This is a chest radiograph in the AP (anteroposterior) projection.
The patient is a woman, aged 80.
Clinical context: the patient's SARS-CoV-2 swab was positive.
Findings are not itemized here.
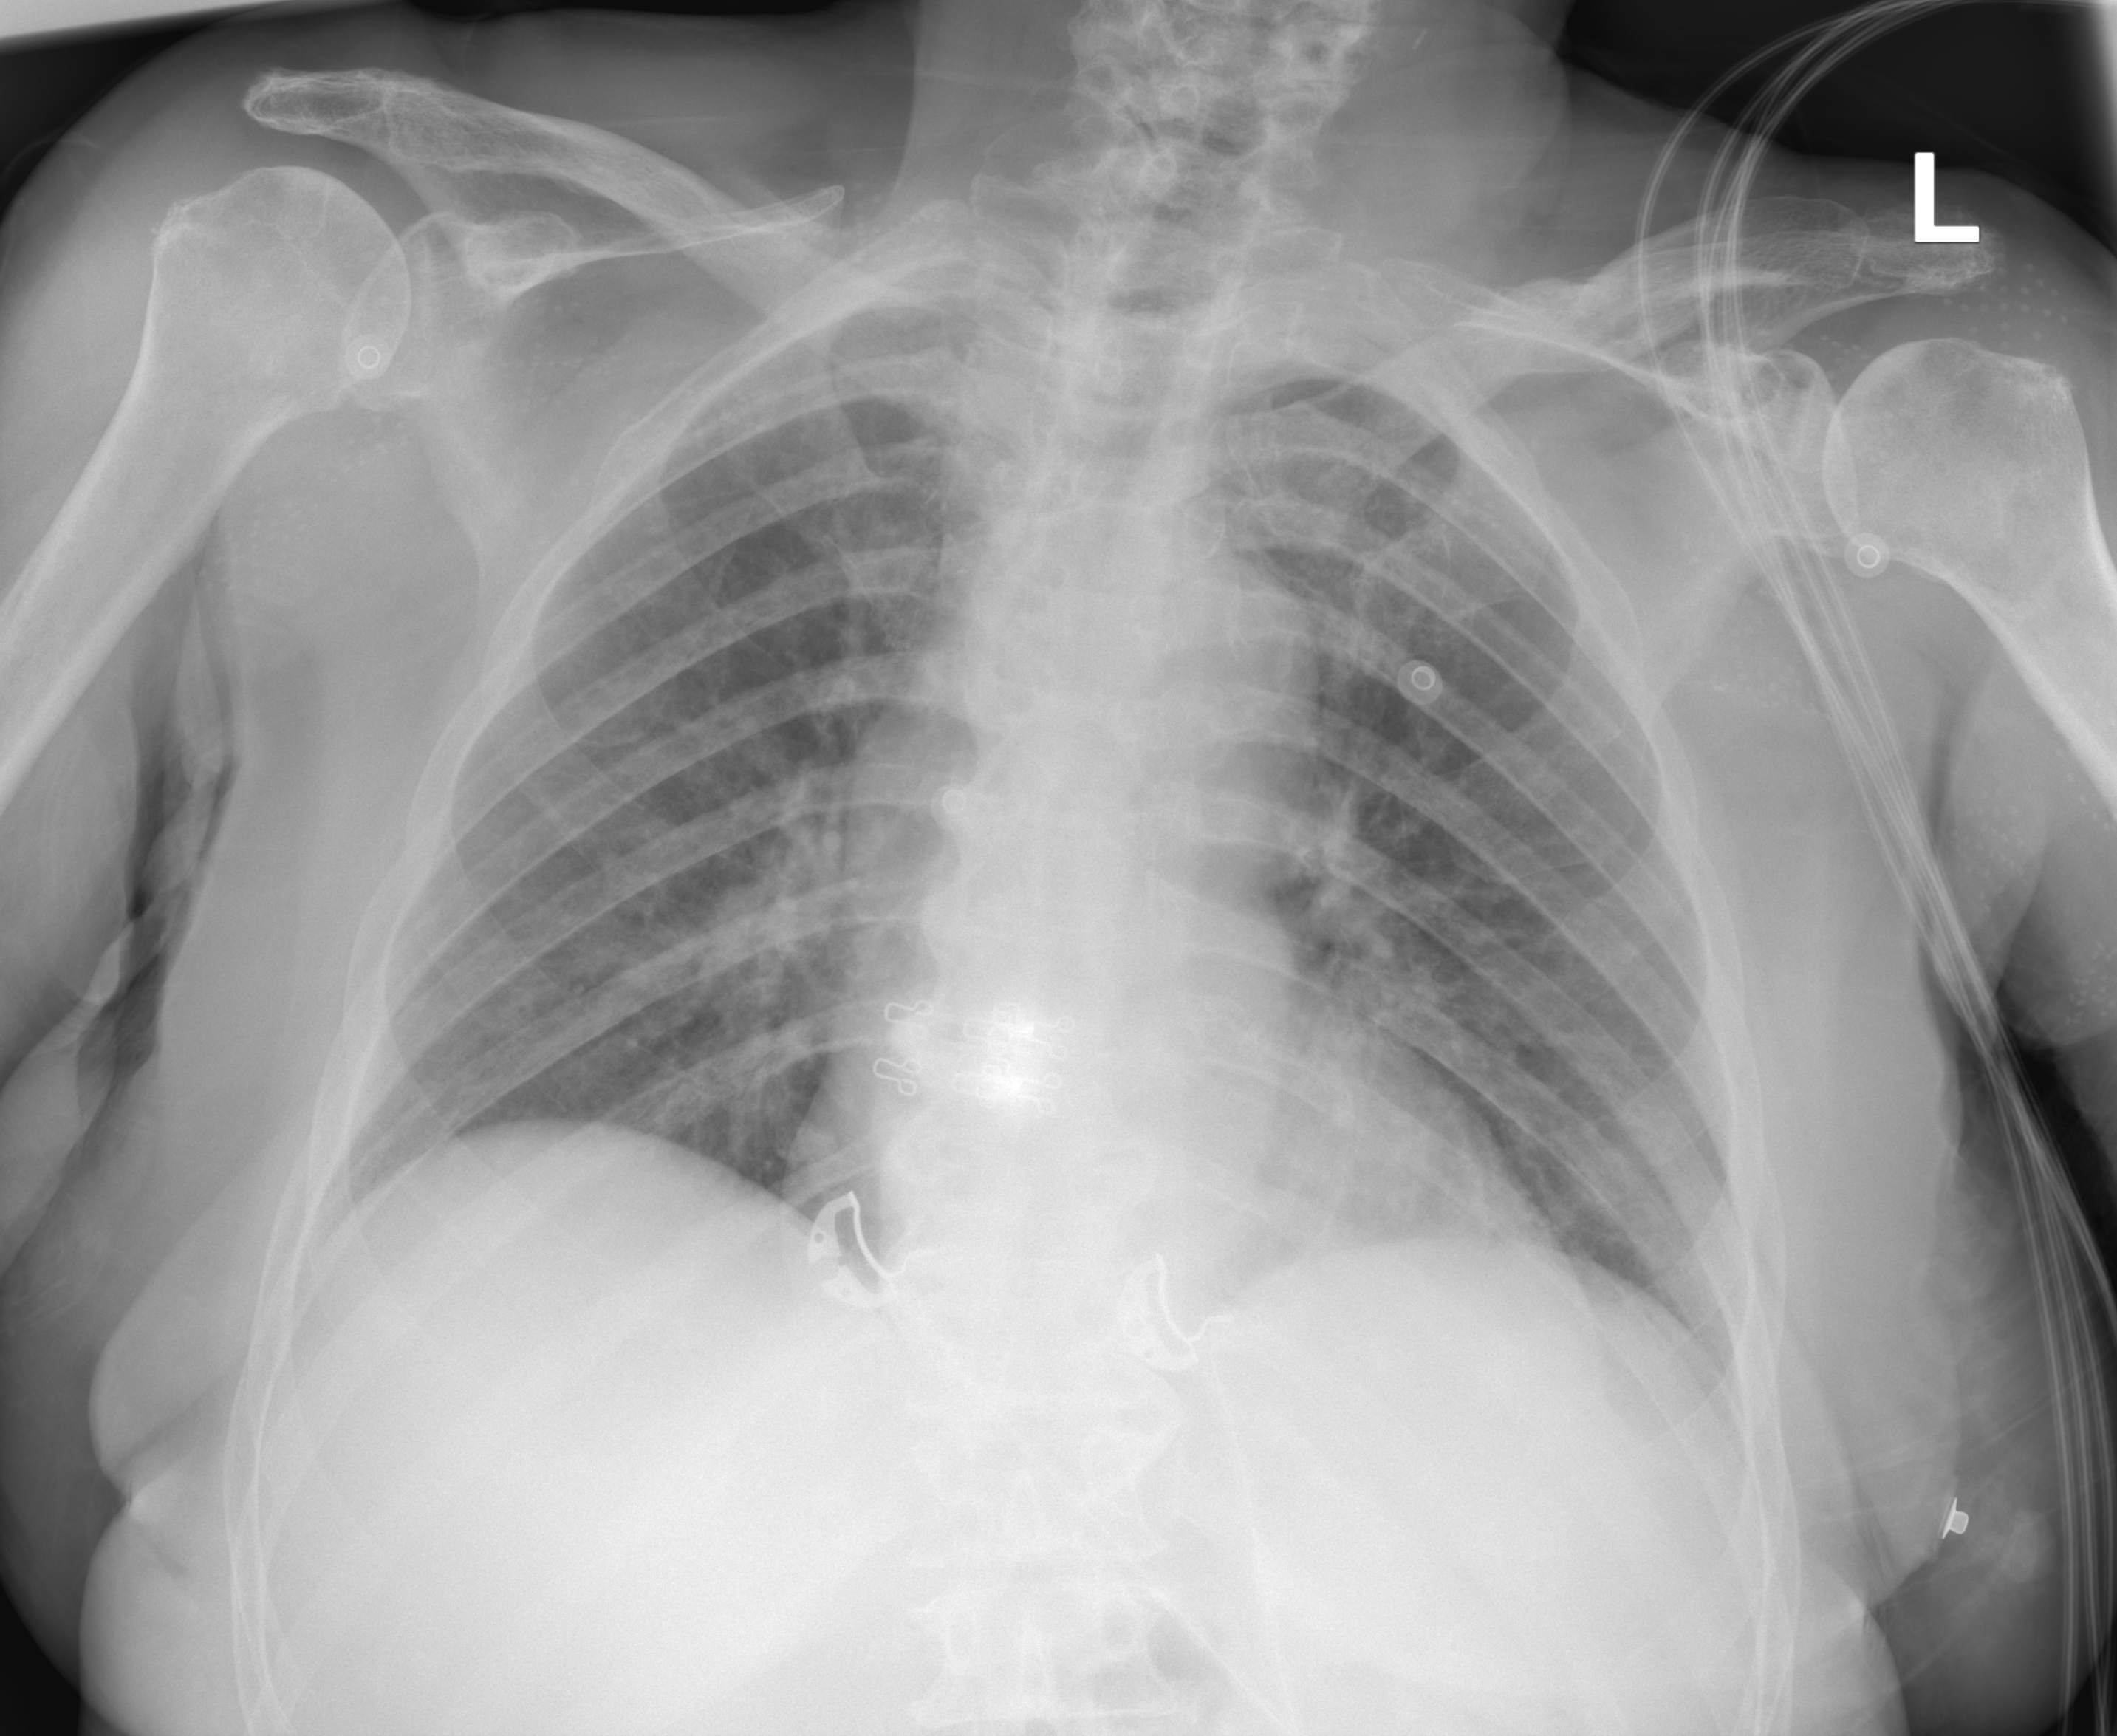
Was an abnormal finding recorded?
No. The examination was labelled as showing no apparent lung abnormality.